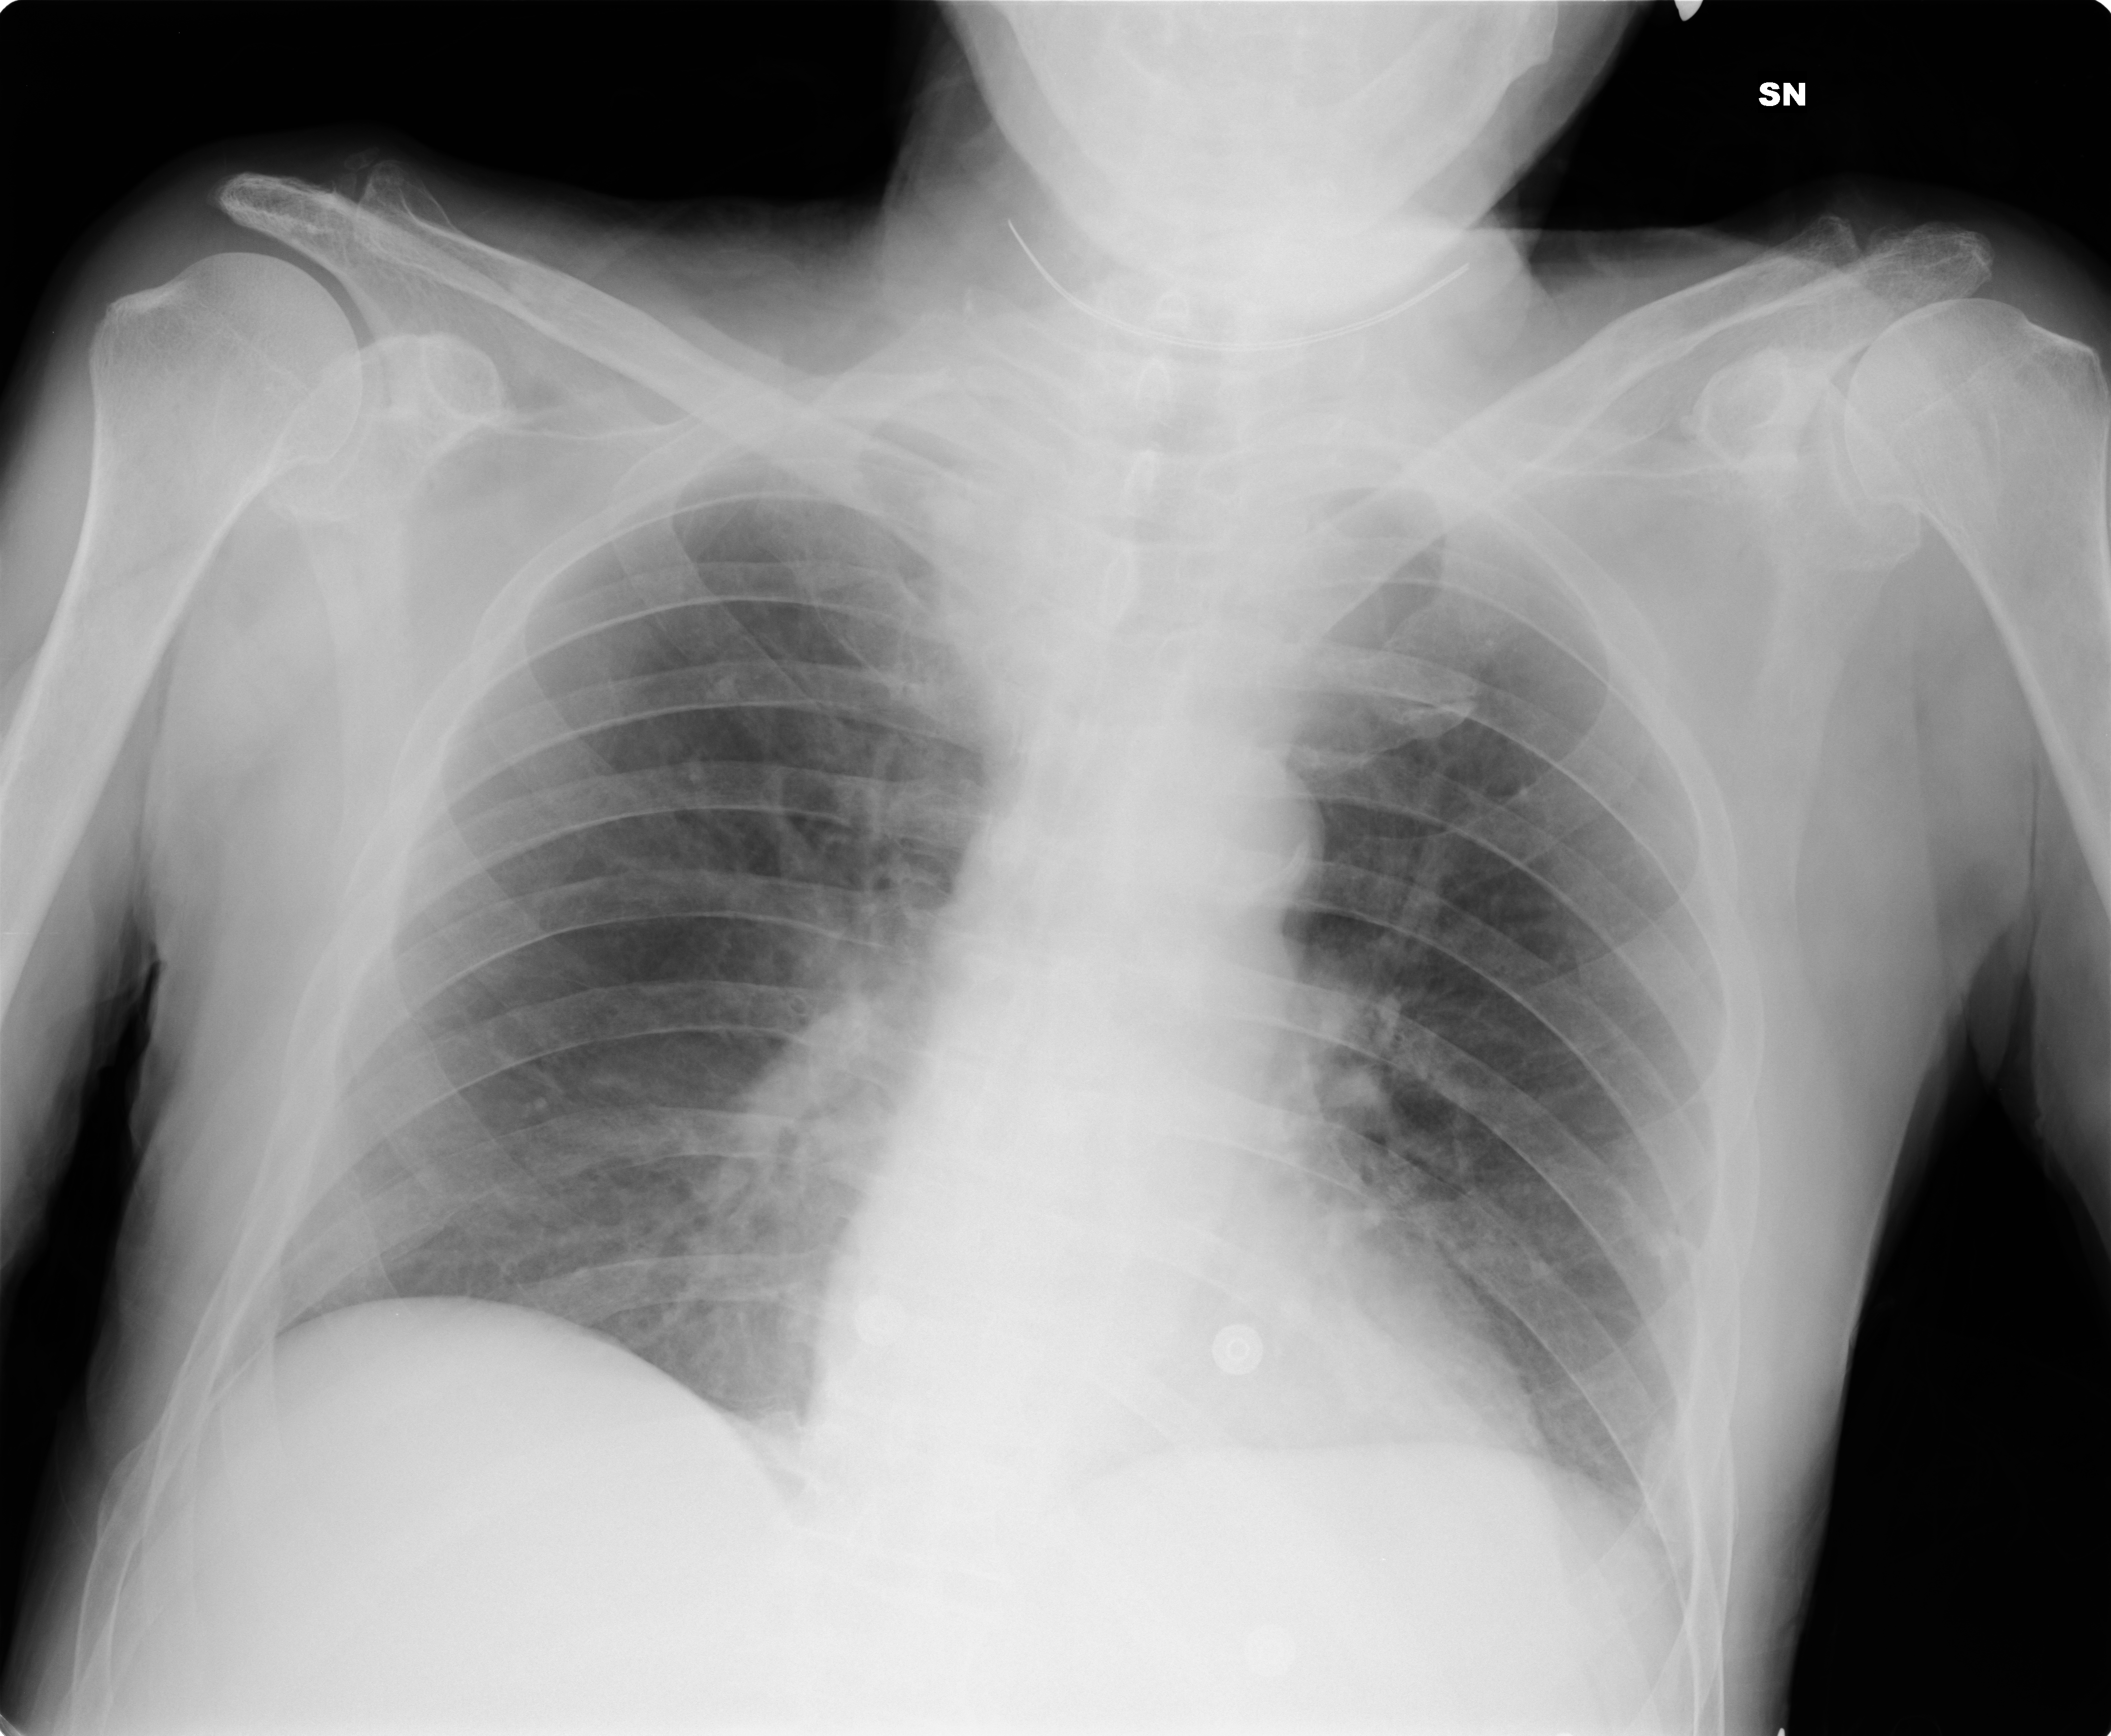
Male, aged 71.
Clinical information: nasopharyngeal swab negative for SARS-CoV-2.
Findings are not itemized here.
Radiograph of the thorax.
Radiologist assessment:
No apparent lung pathology.